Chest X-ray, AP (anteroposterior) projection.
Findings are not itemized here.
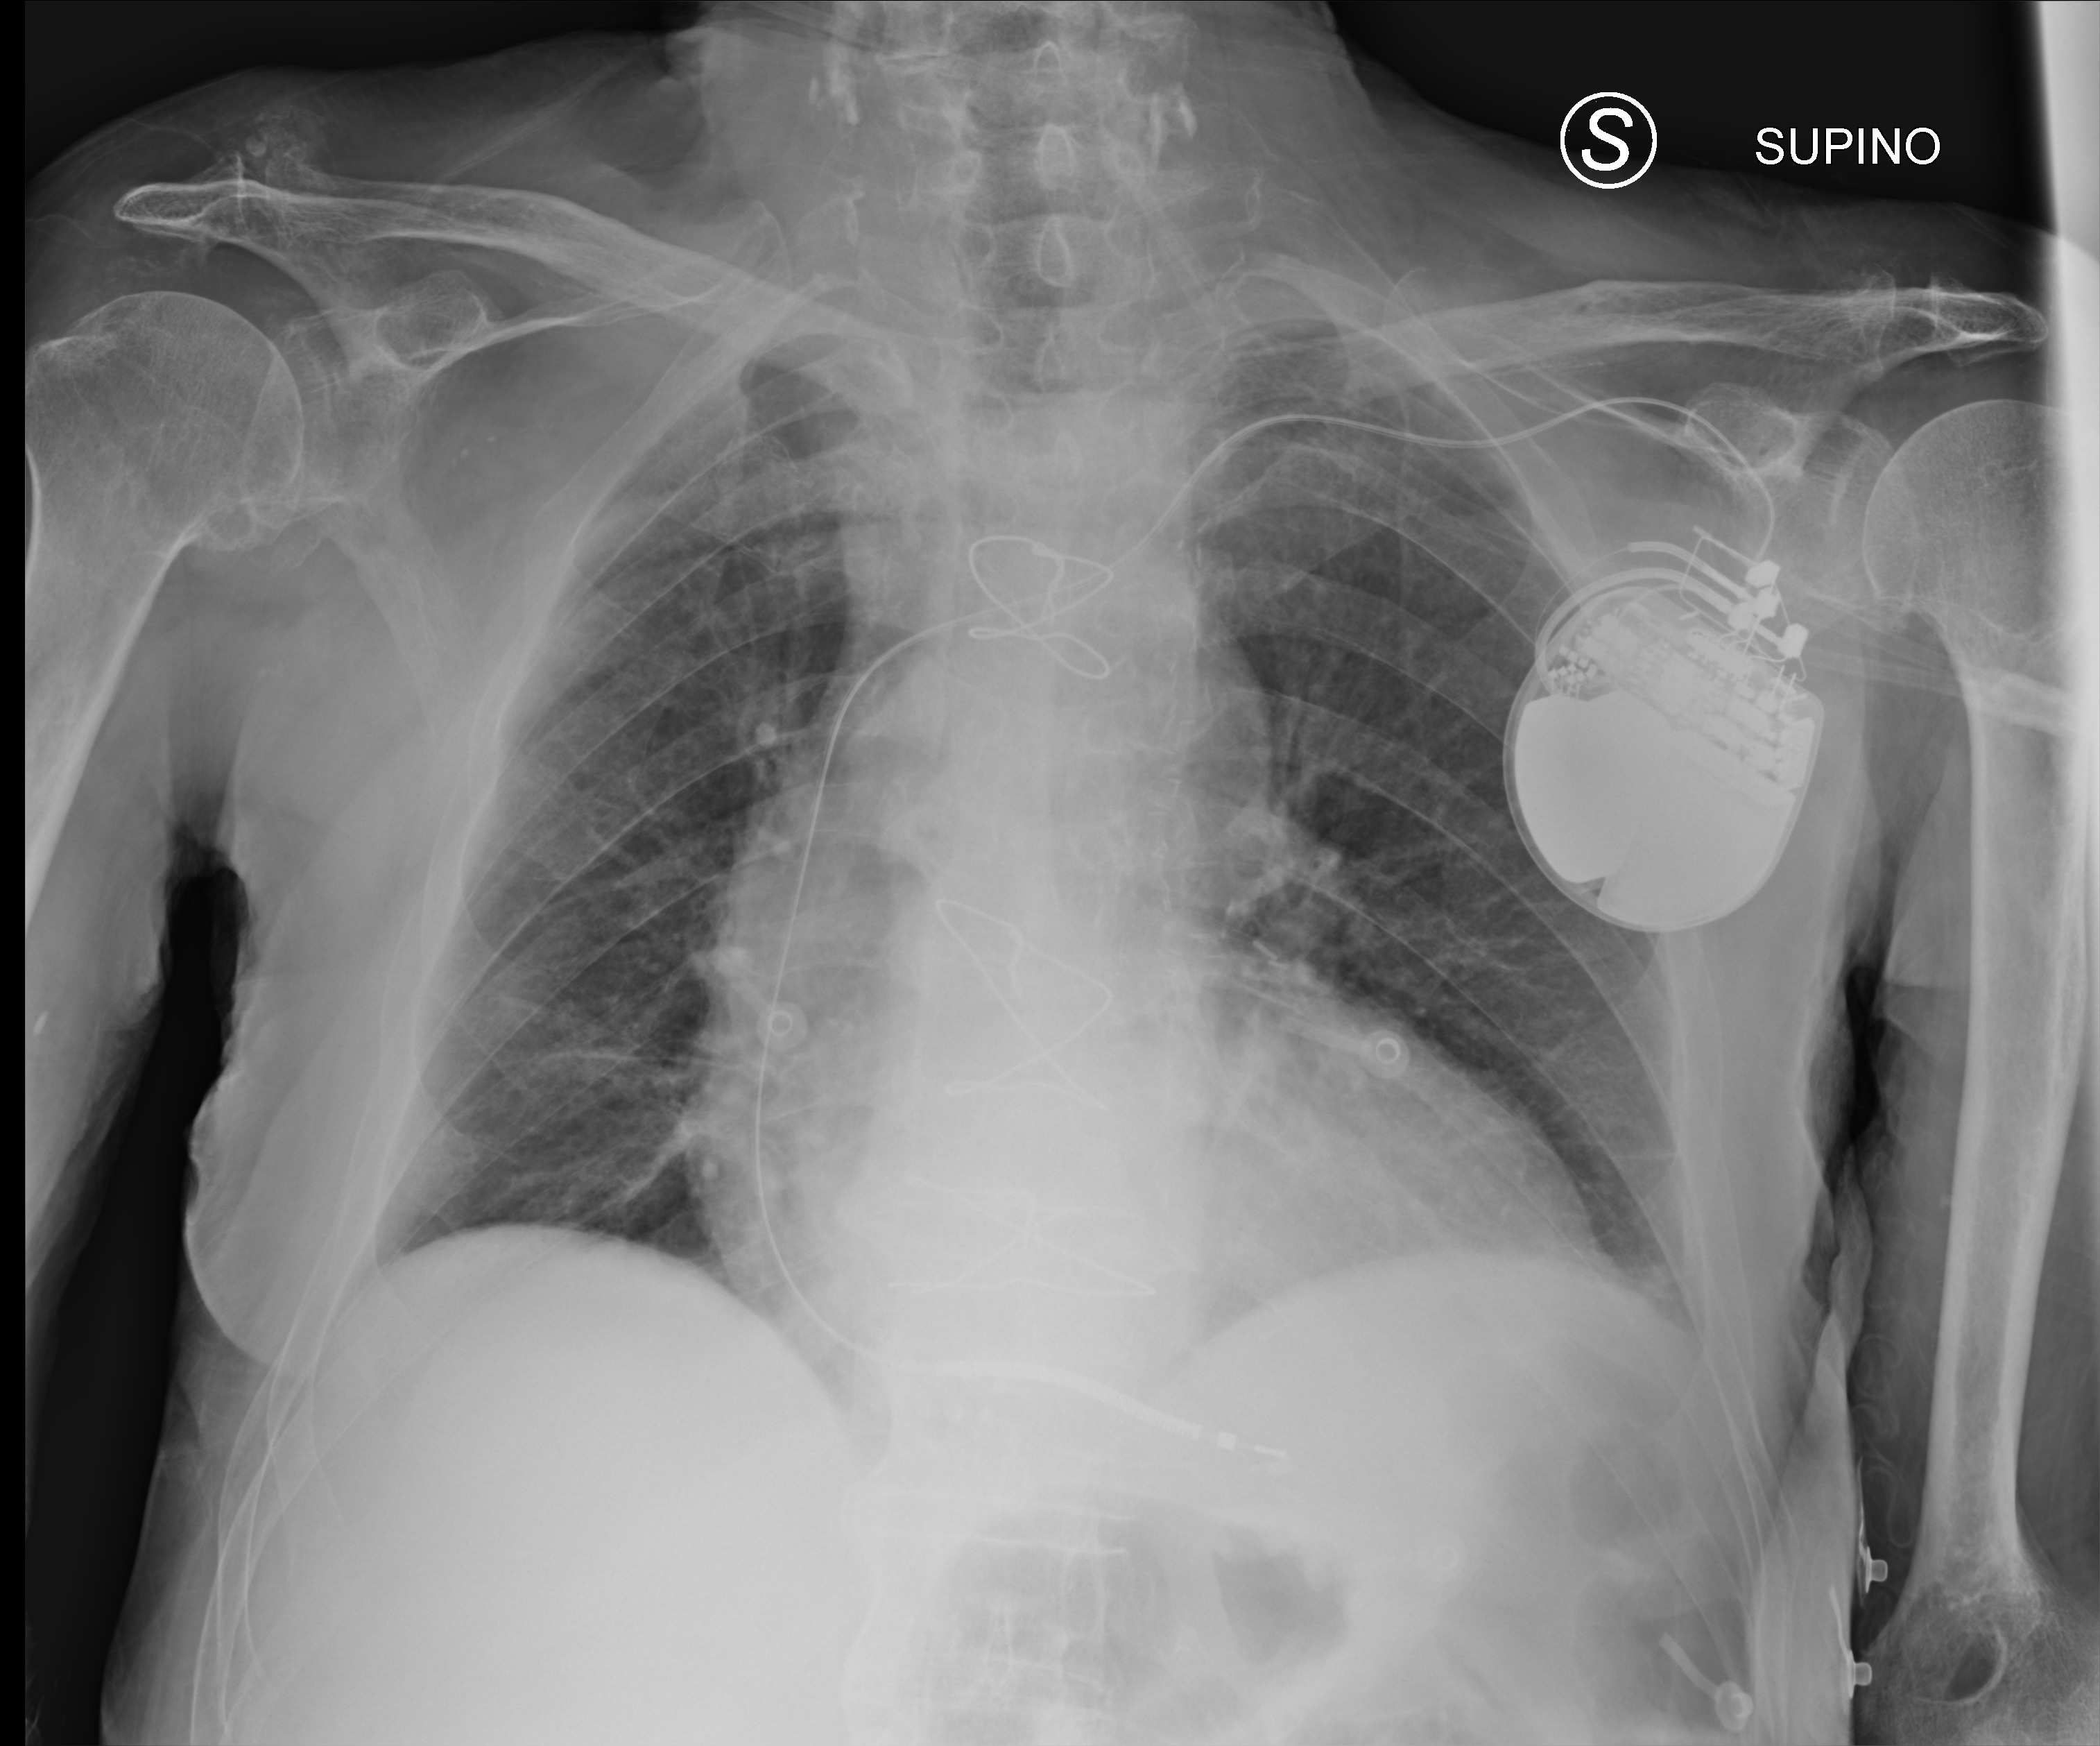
A nasopharyngeal swab did not detect SARS-CoV-2 in this patient.
The examination was classed as showing a radiological finding.